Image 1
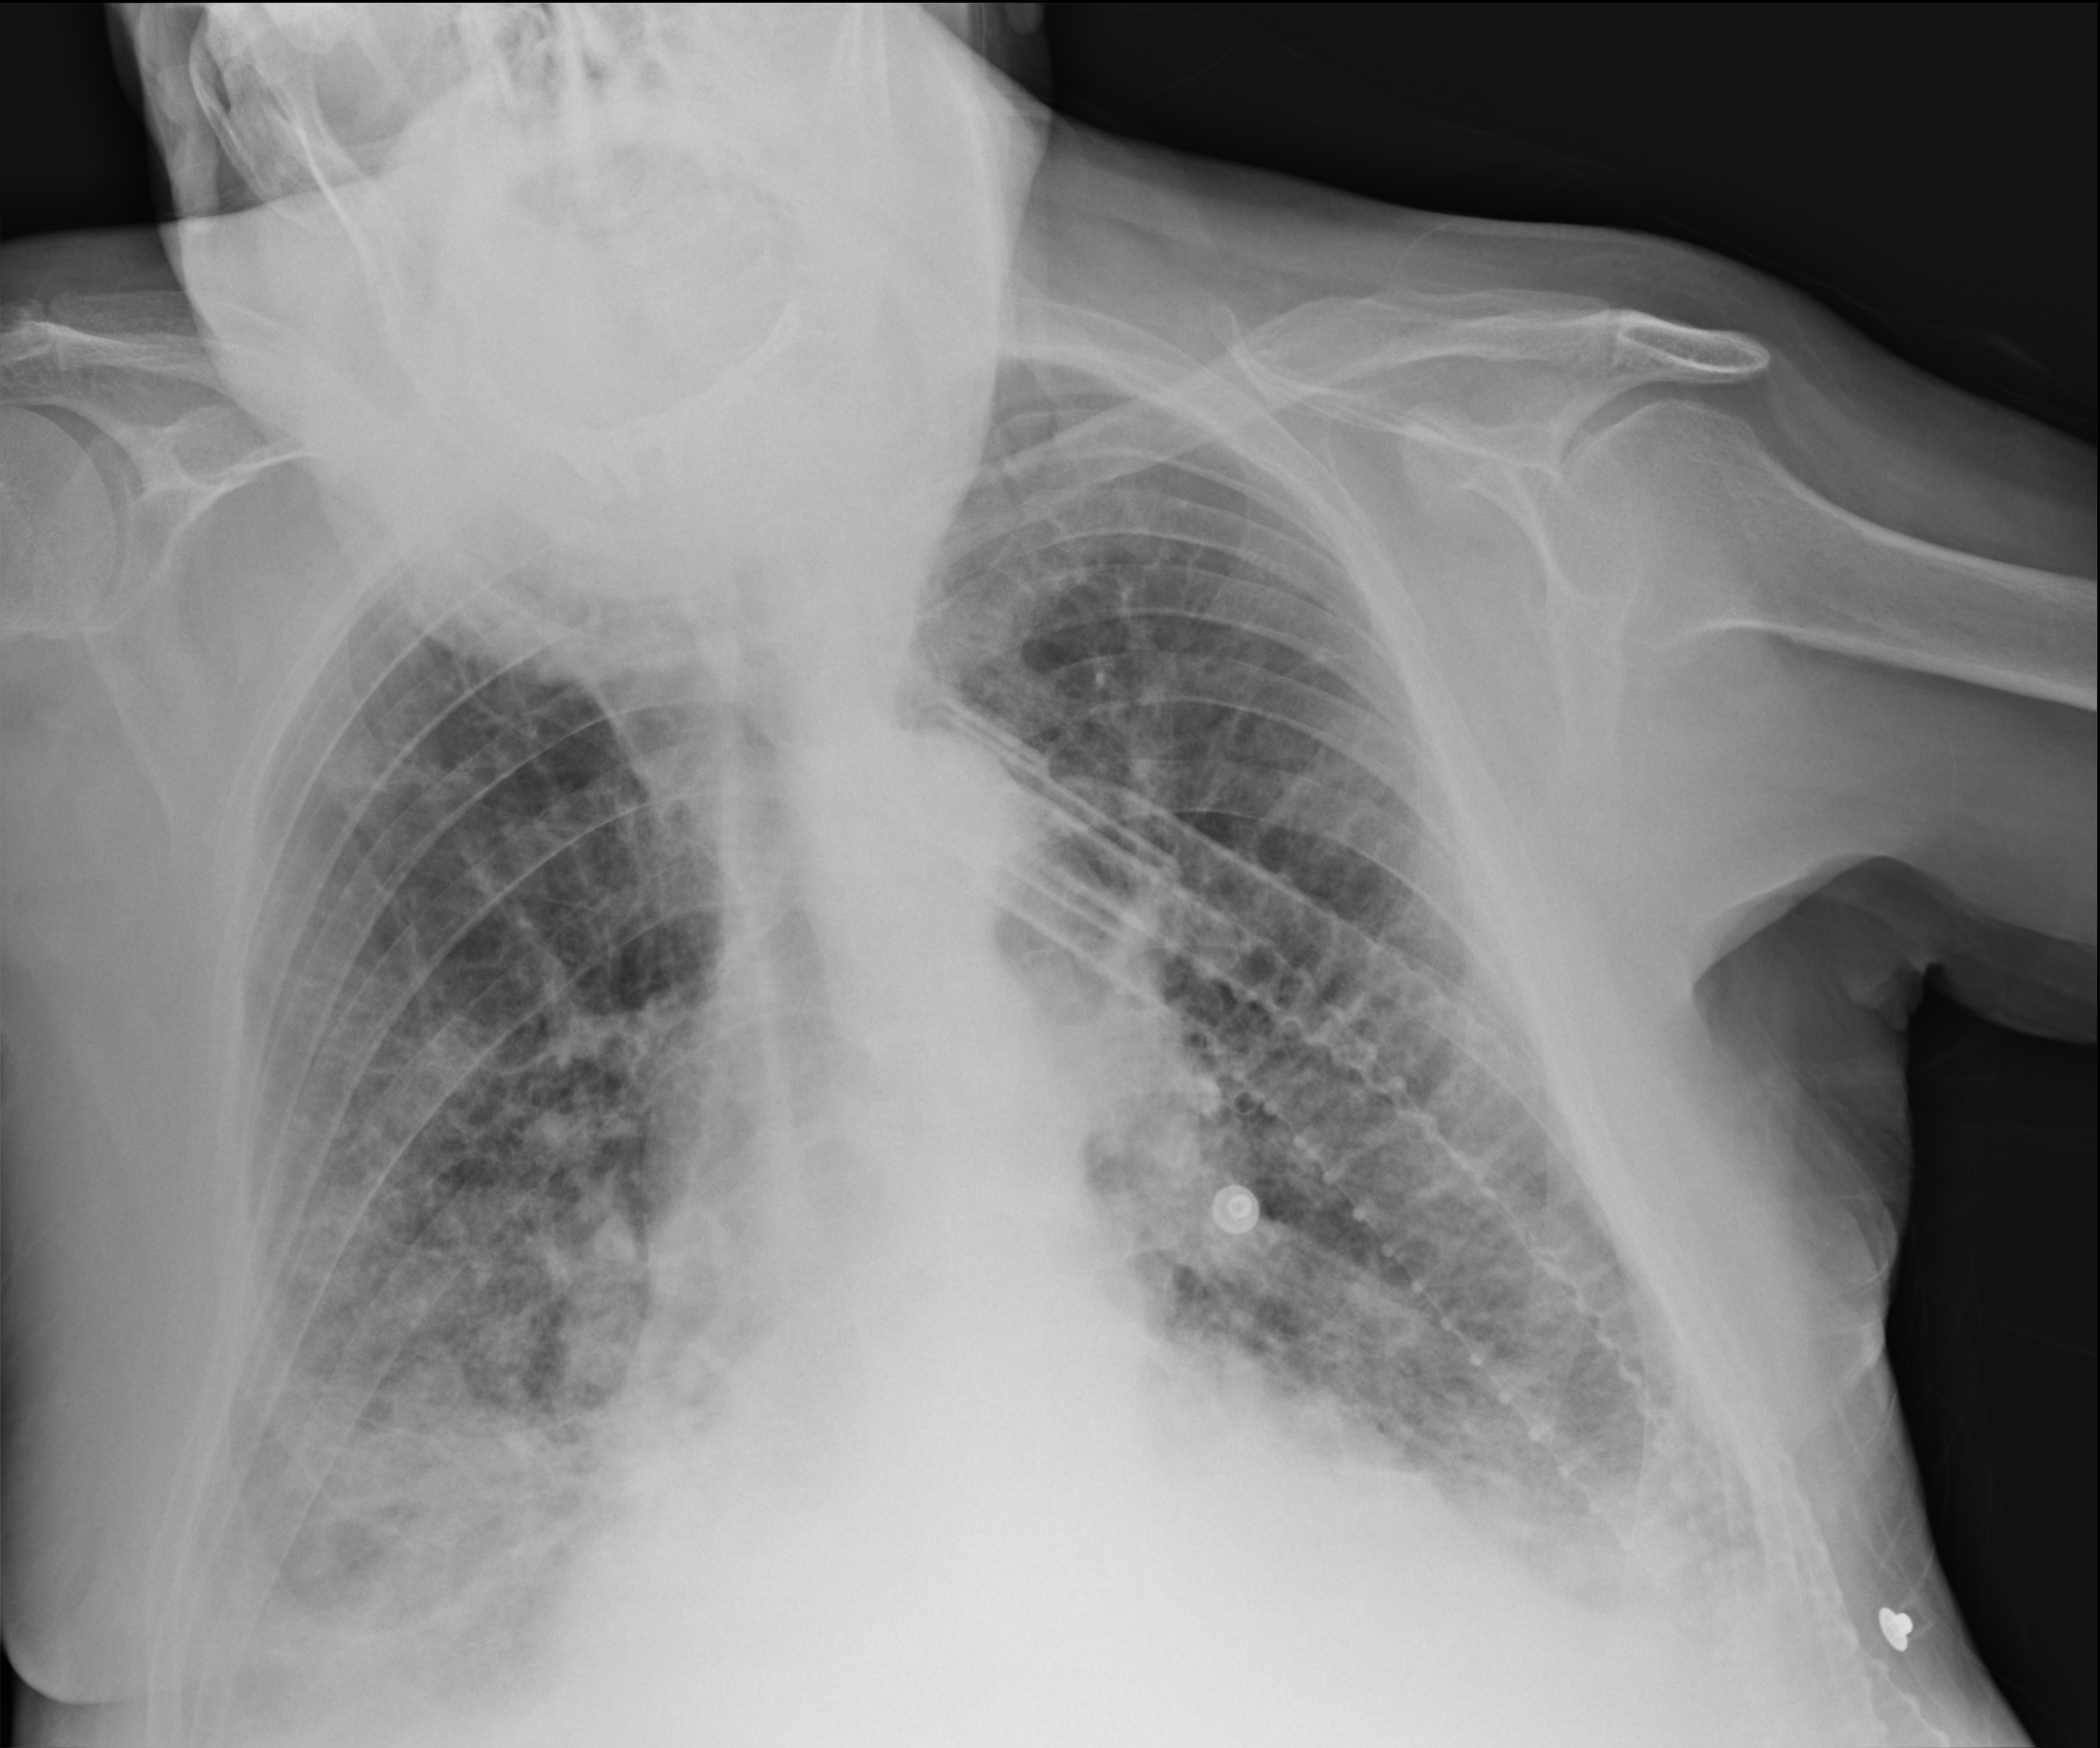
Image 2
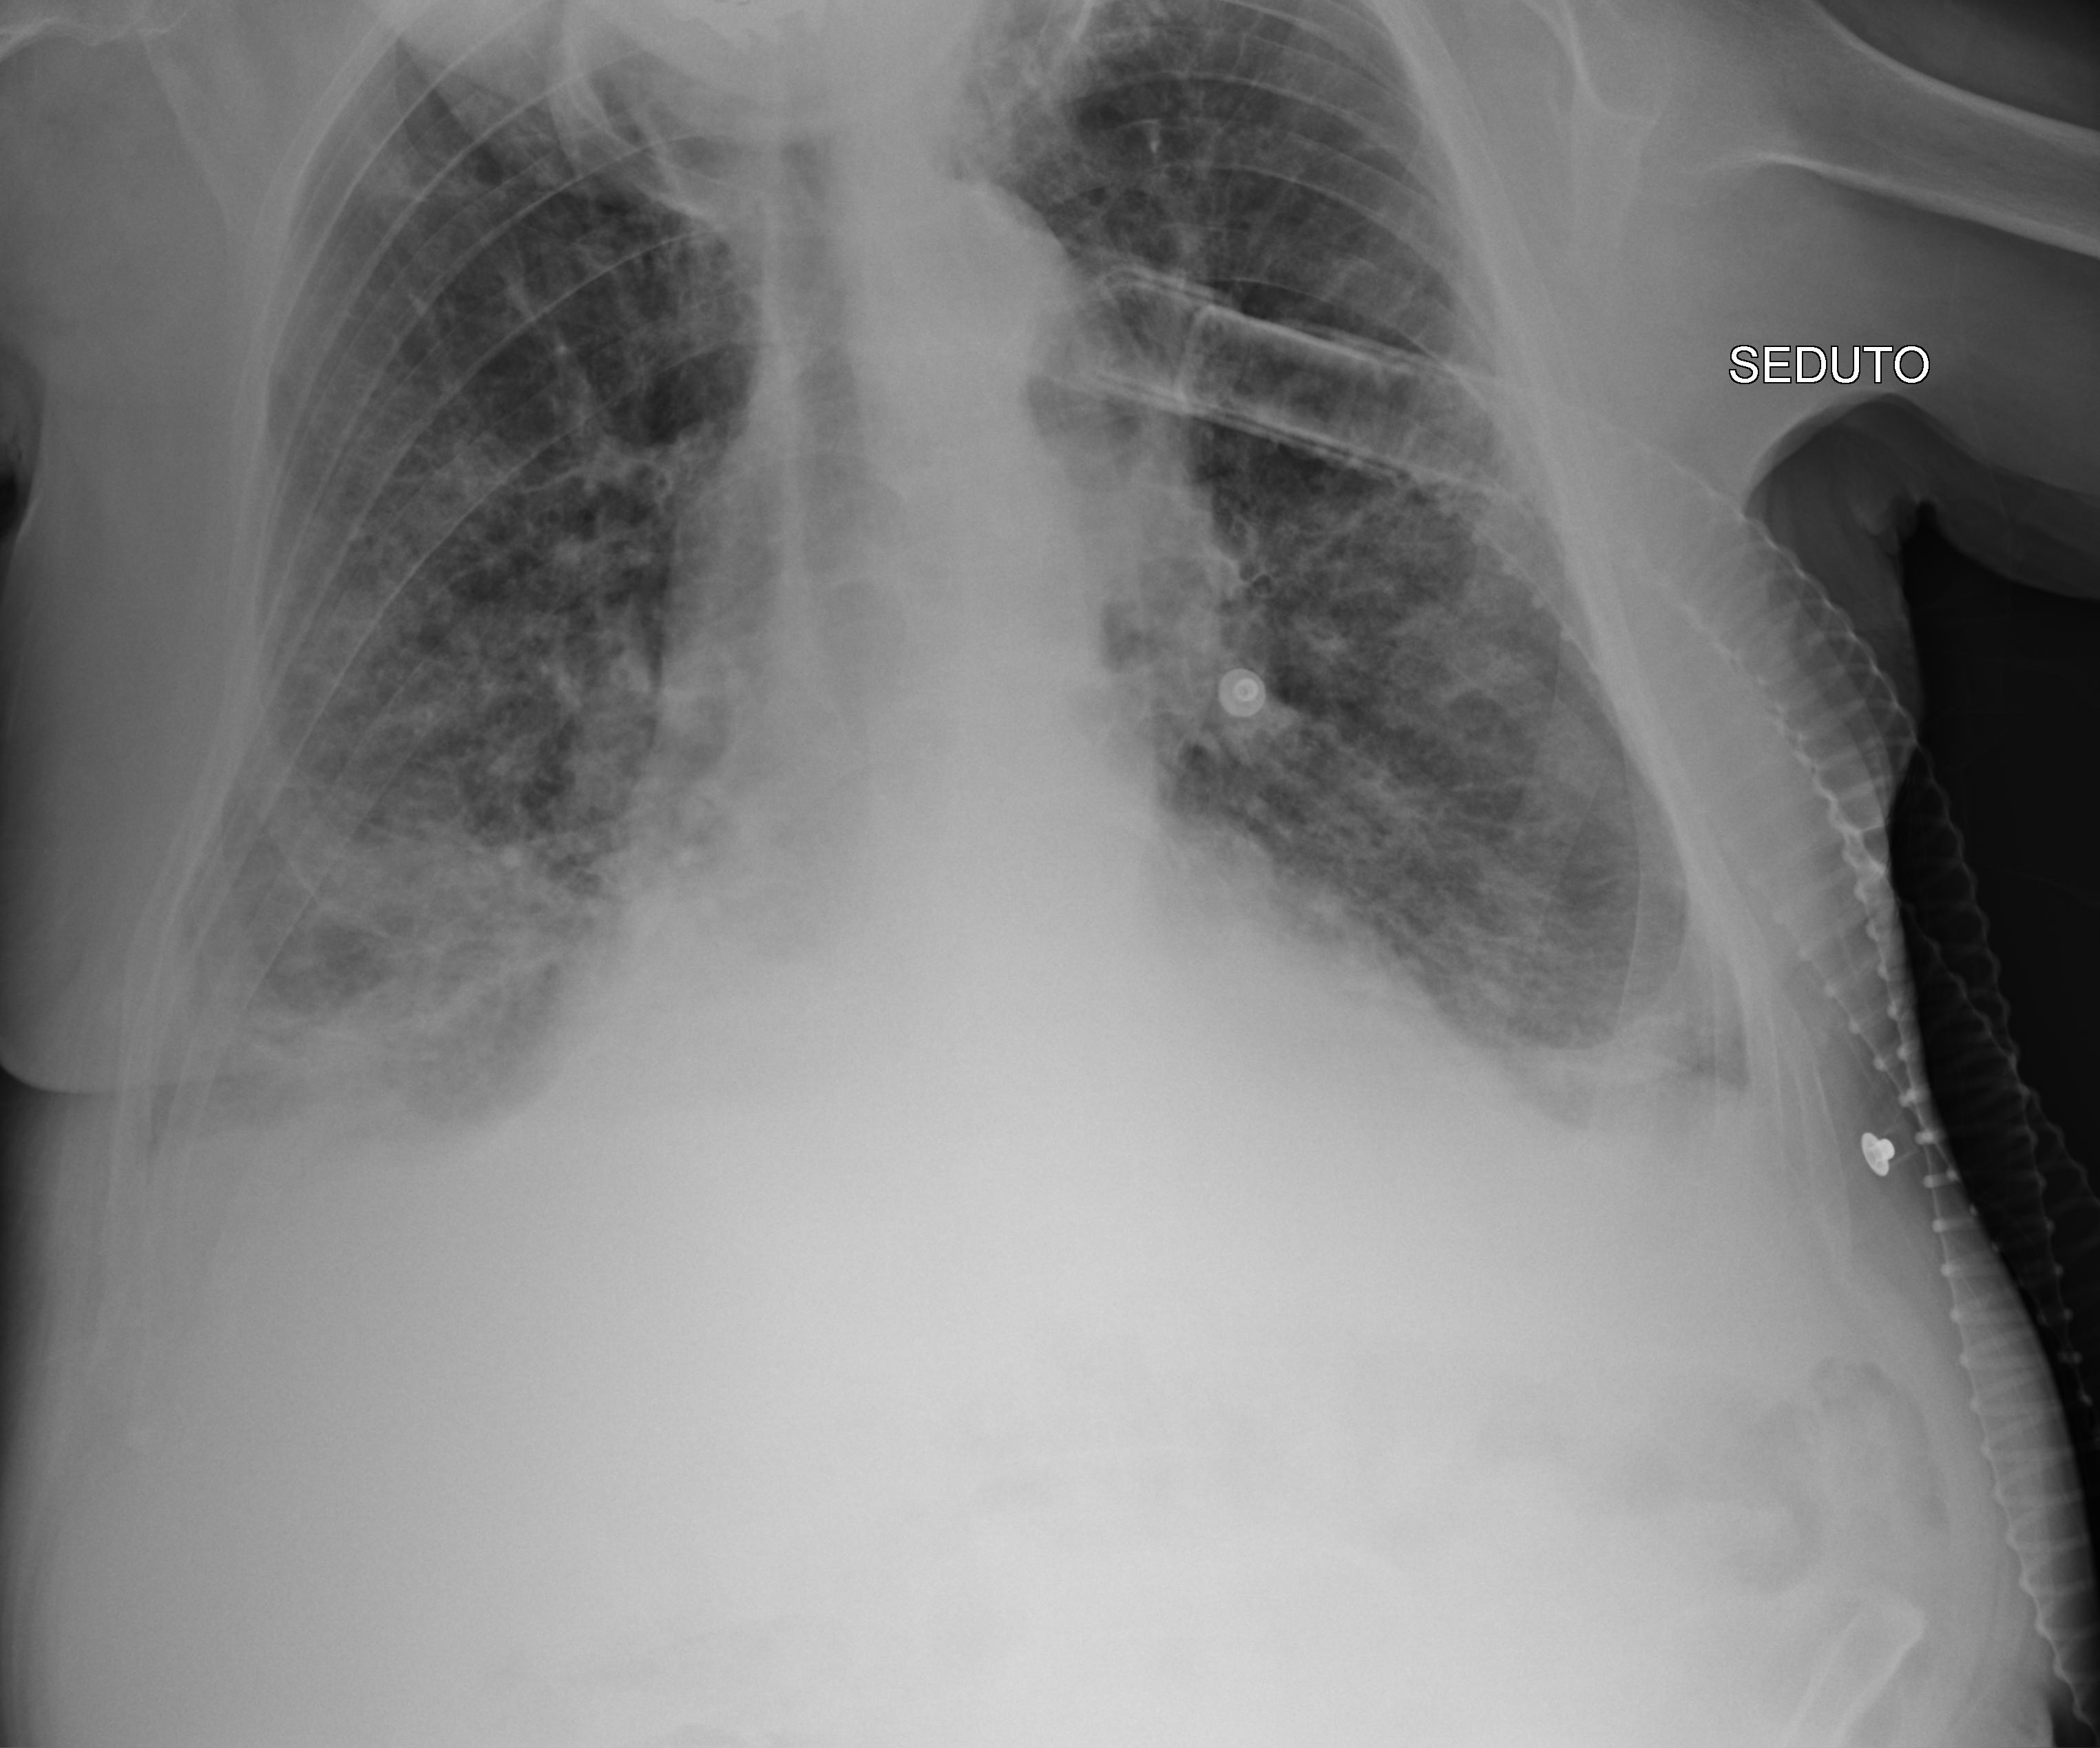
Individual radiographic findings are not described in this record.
{
  "study": "CXR",
  "view": "AP (Image 1), AP (Image 2)",
  "sars_cov_2_swab": "negative (virus not detected)",
  "finding_label": "abnormal (finding recorded)"
}